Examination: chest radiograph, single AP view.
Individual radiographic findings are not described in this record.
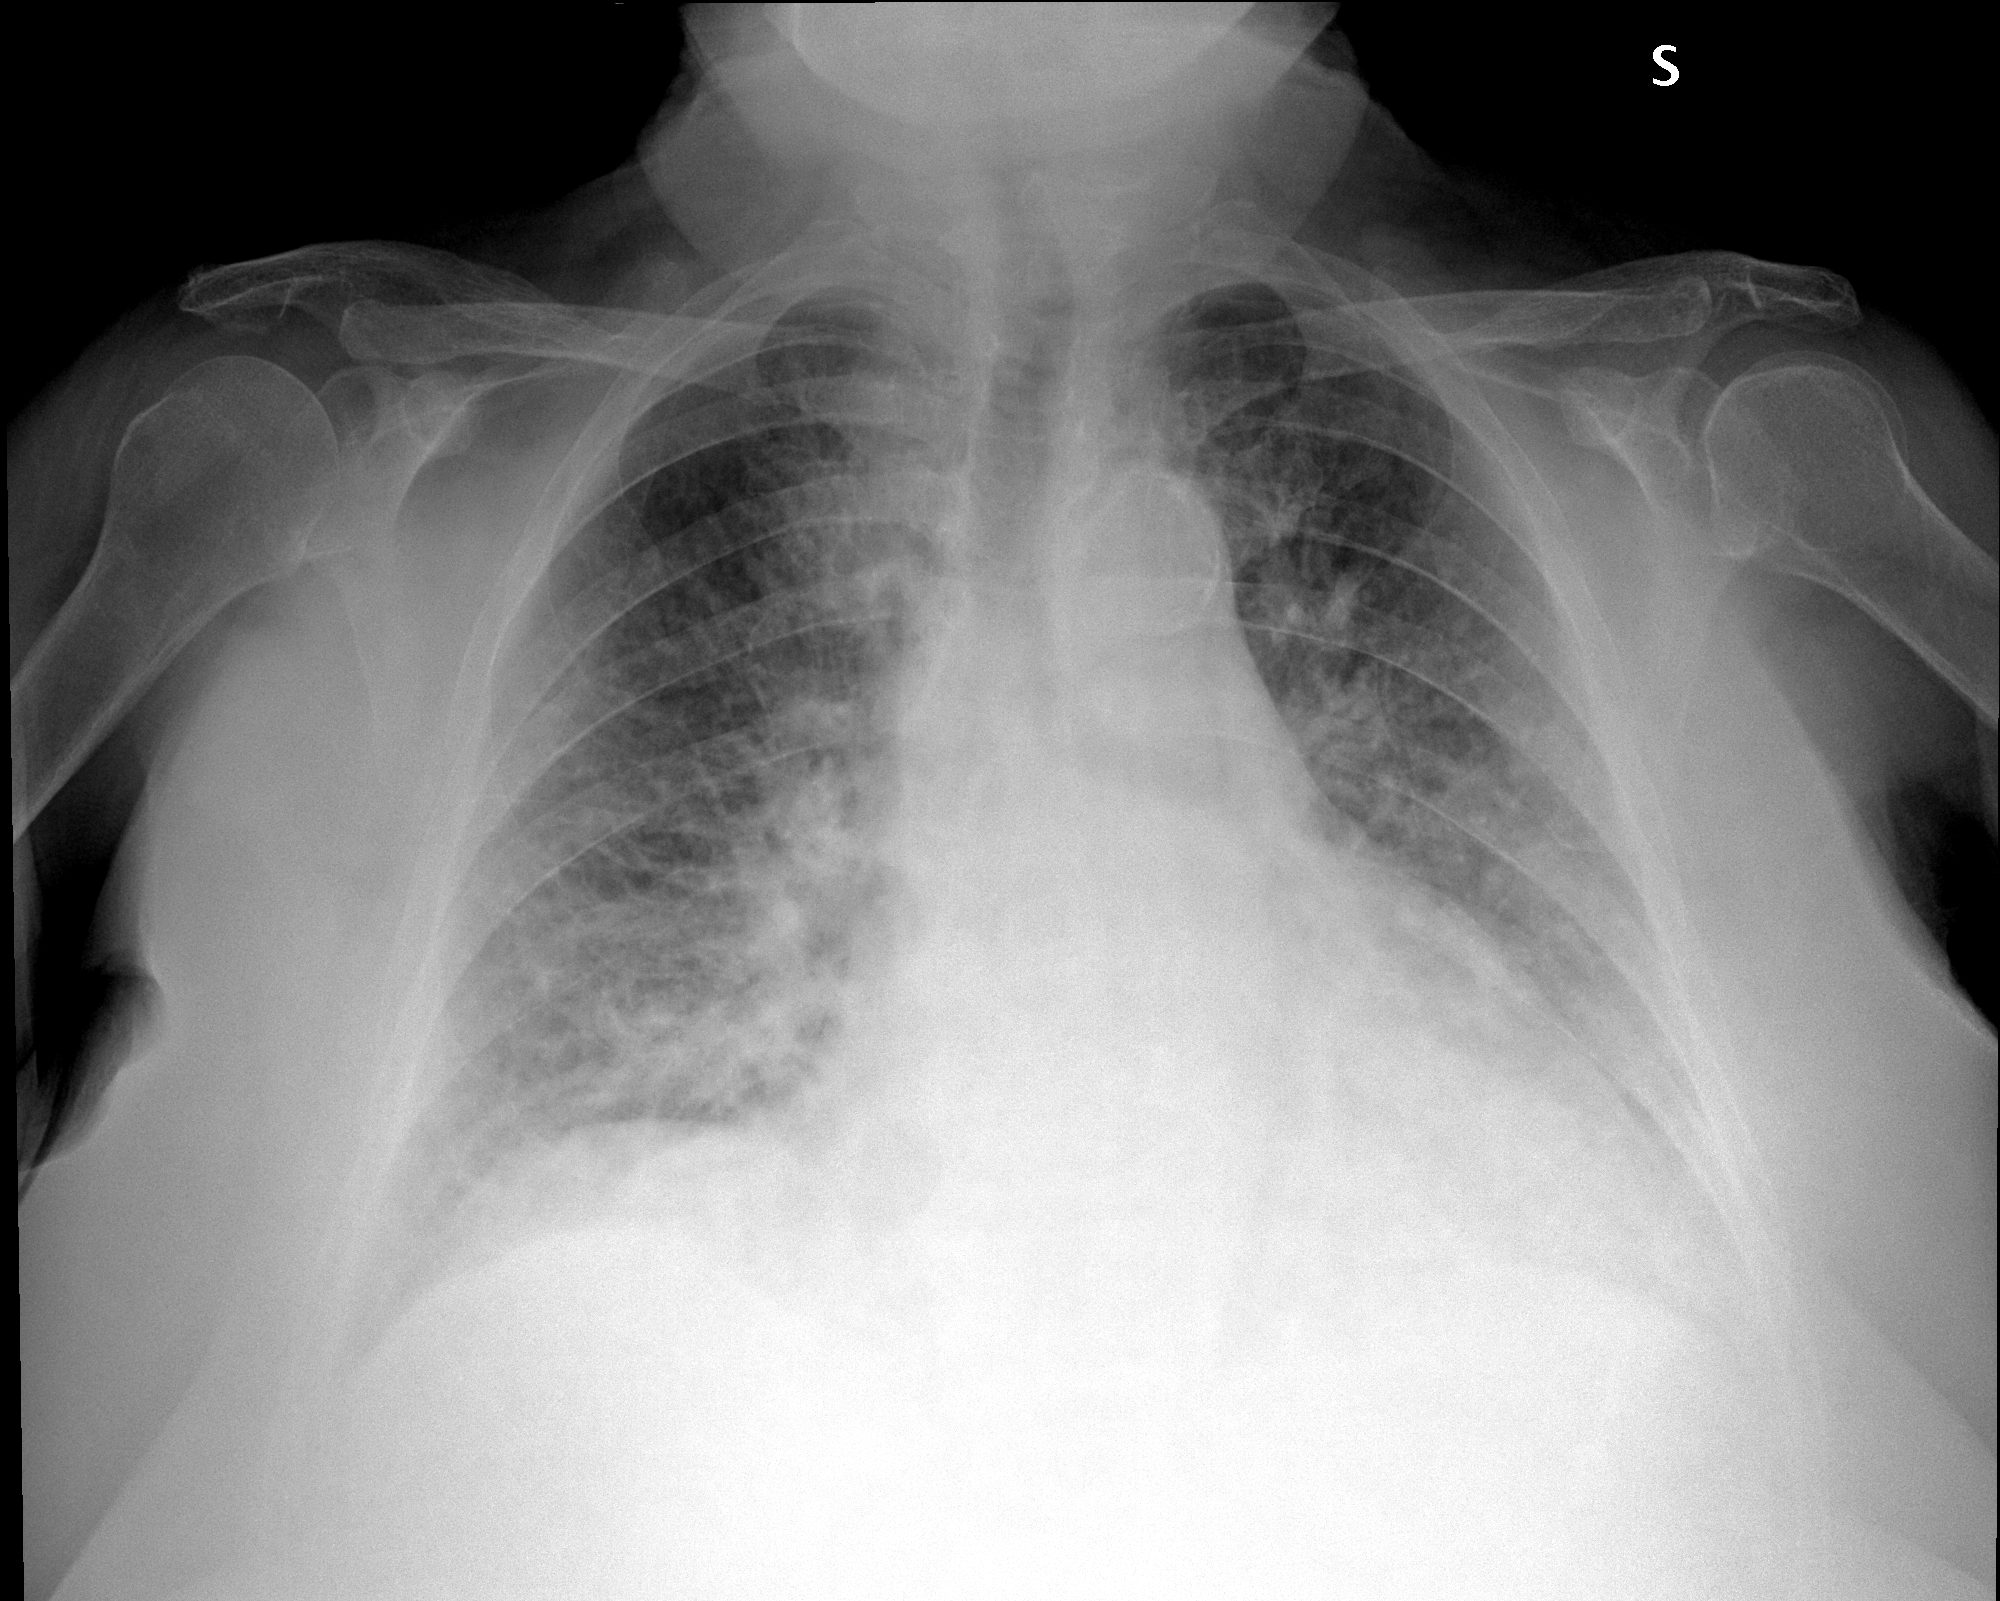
SARS-CoV-2 swab:
Negative.
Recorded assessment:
Radiological finding recorded.